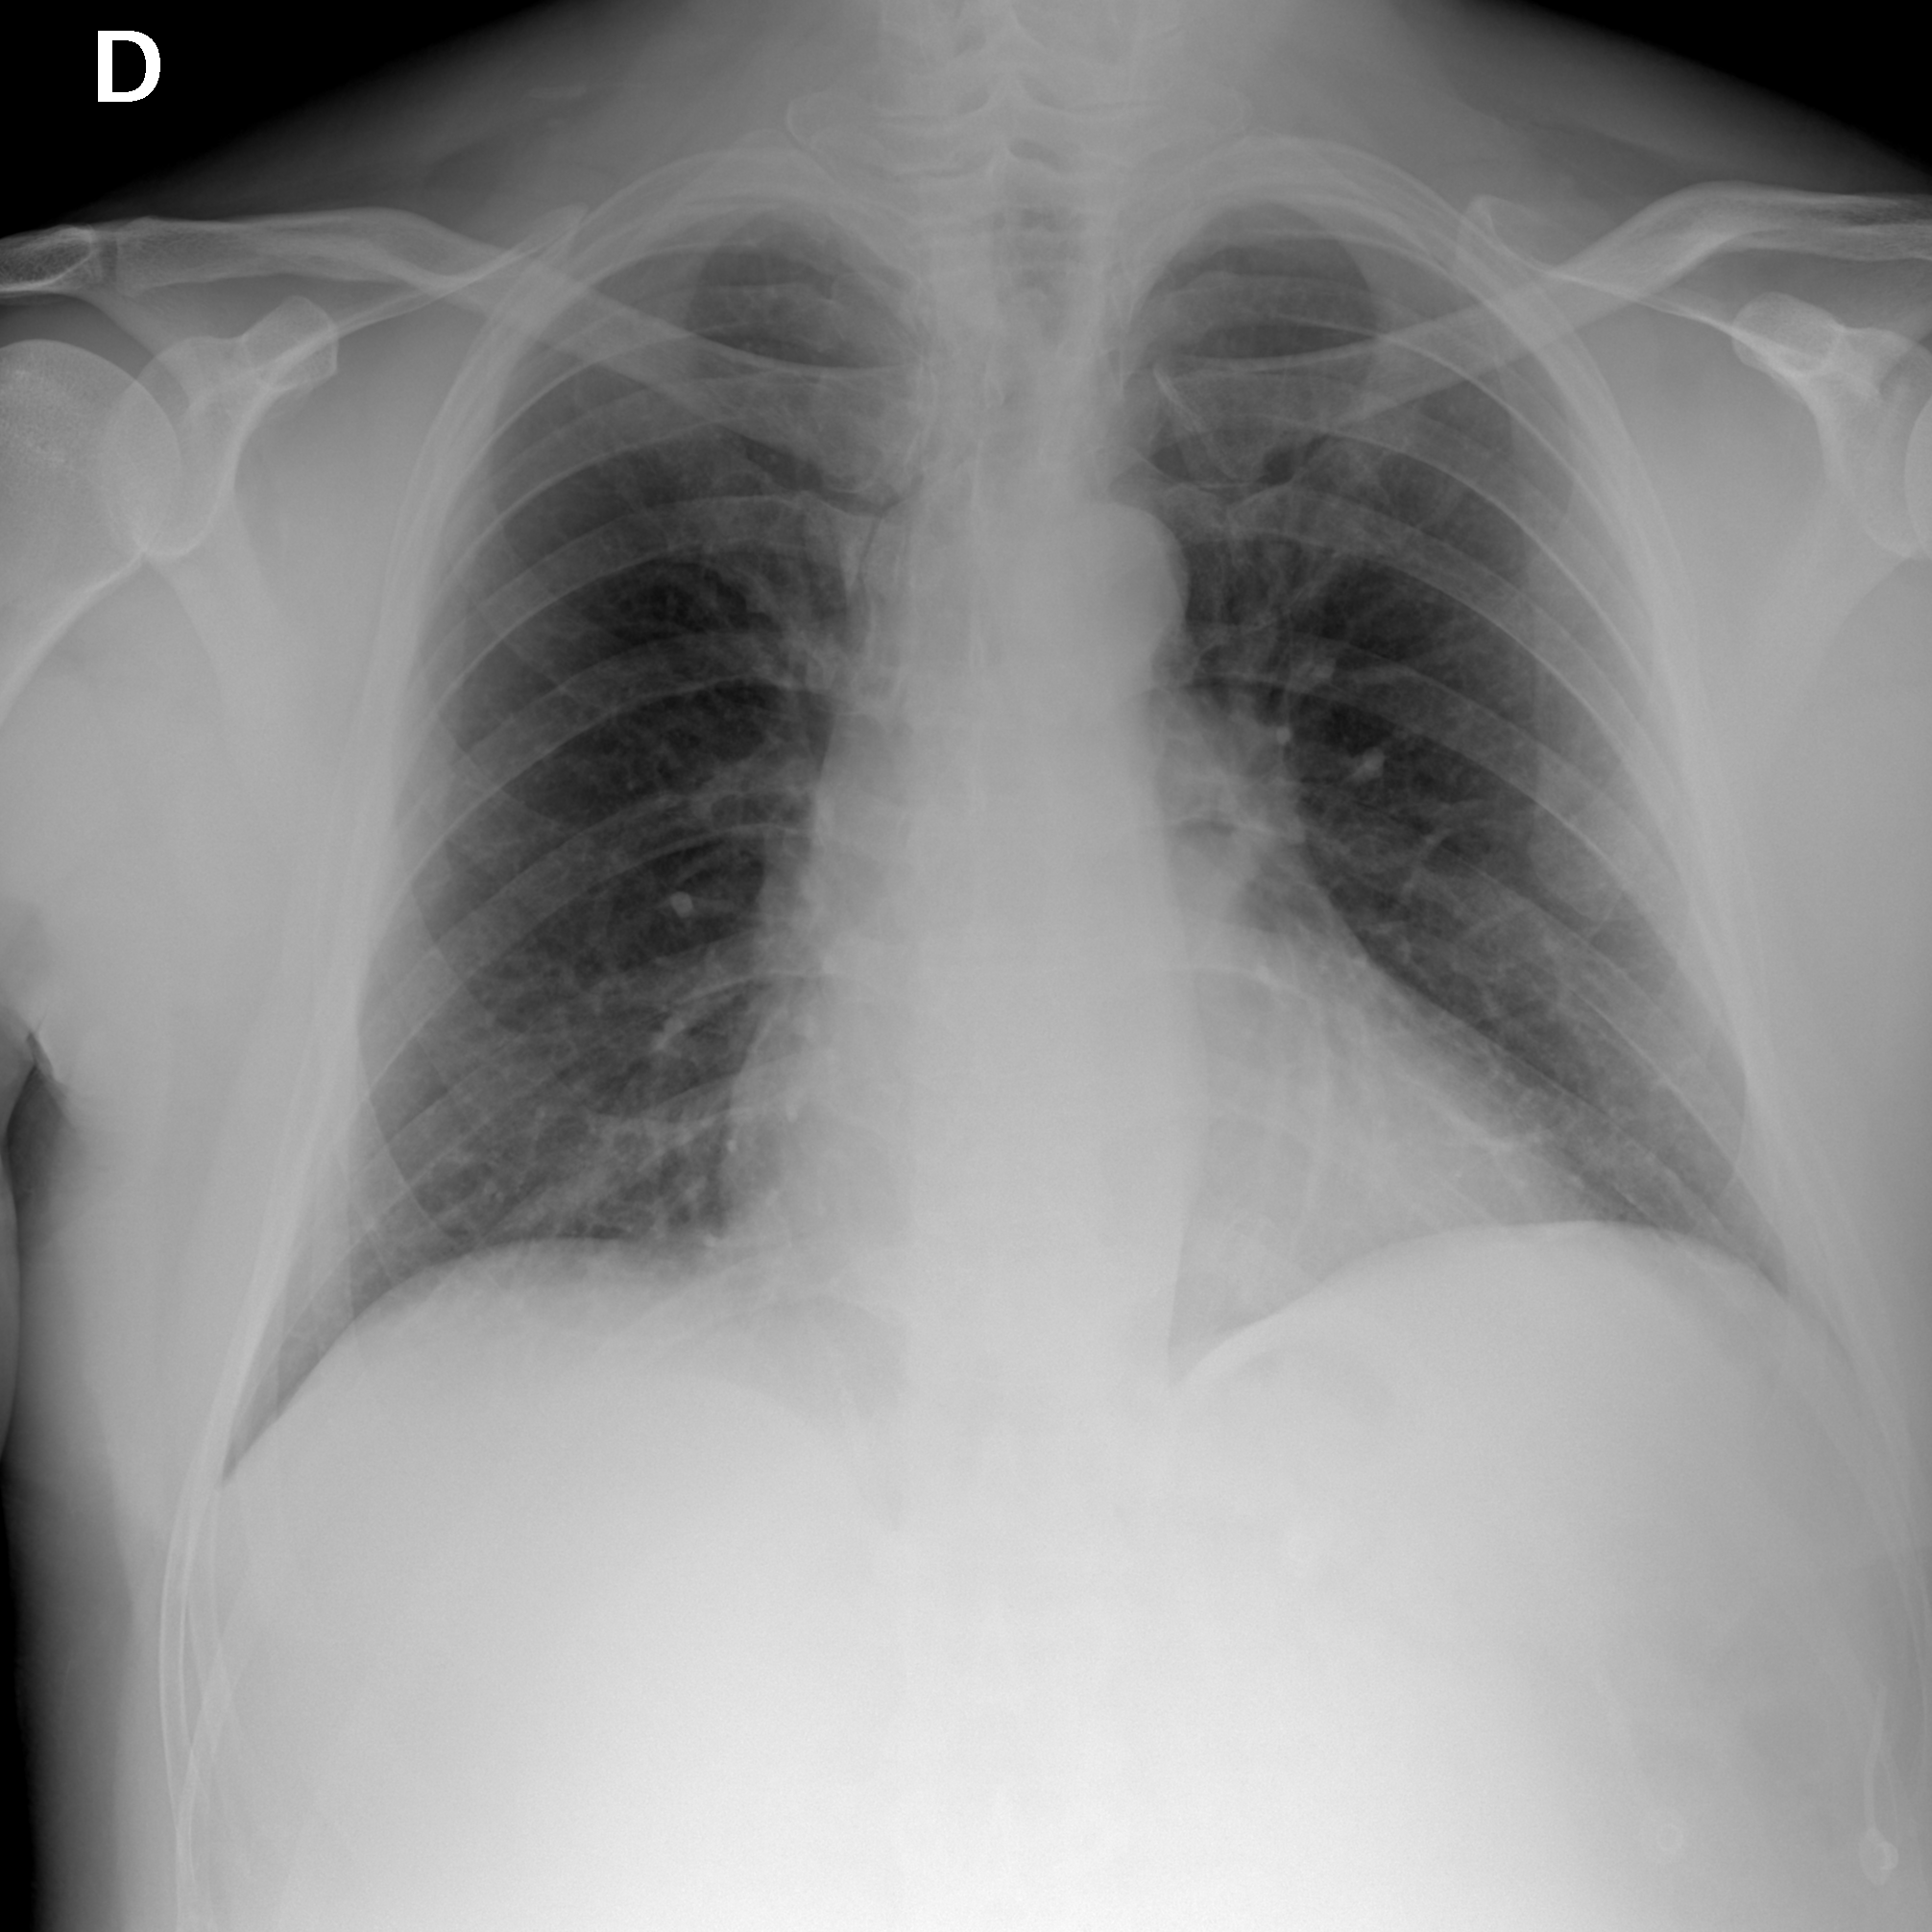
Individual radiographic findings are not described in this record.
Radiograph of the thorax, anteroposterior (AP) projection.
A nasopharyngeal swab confirmed SARS-CoV-2 infection in this patient.